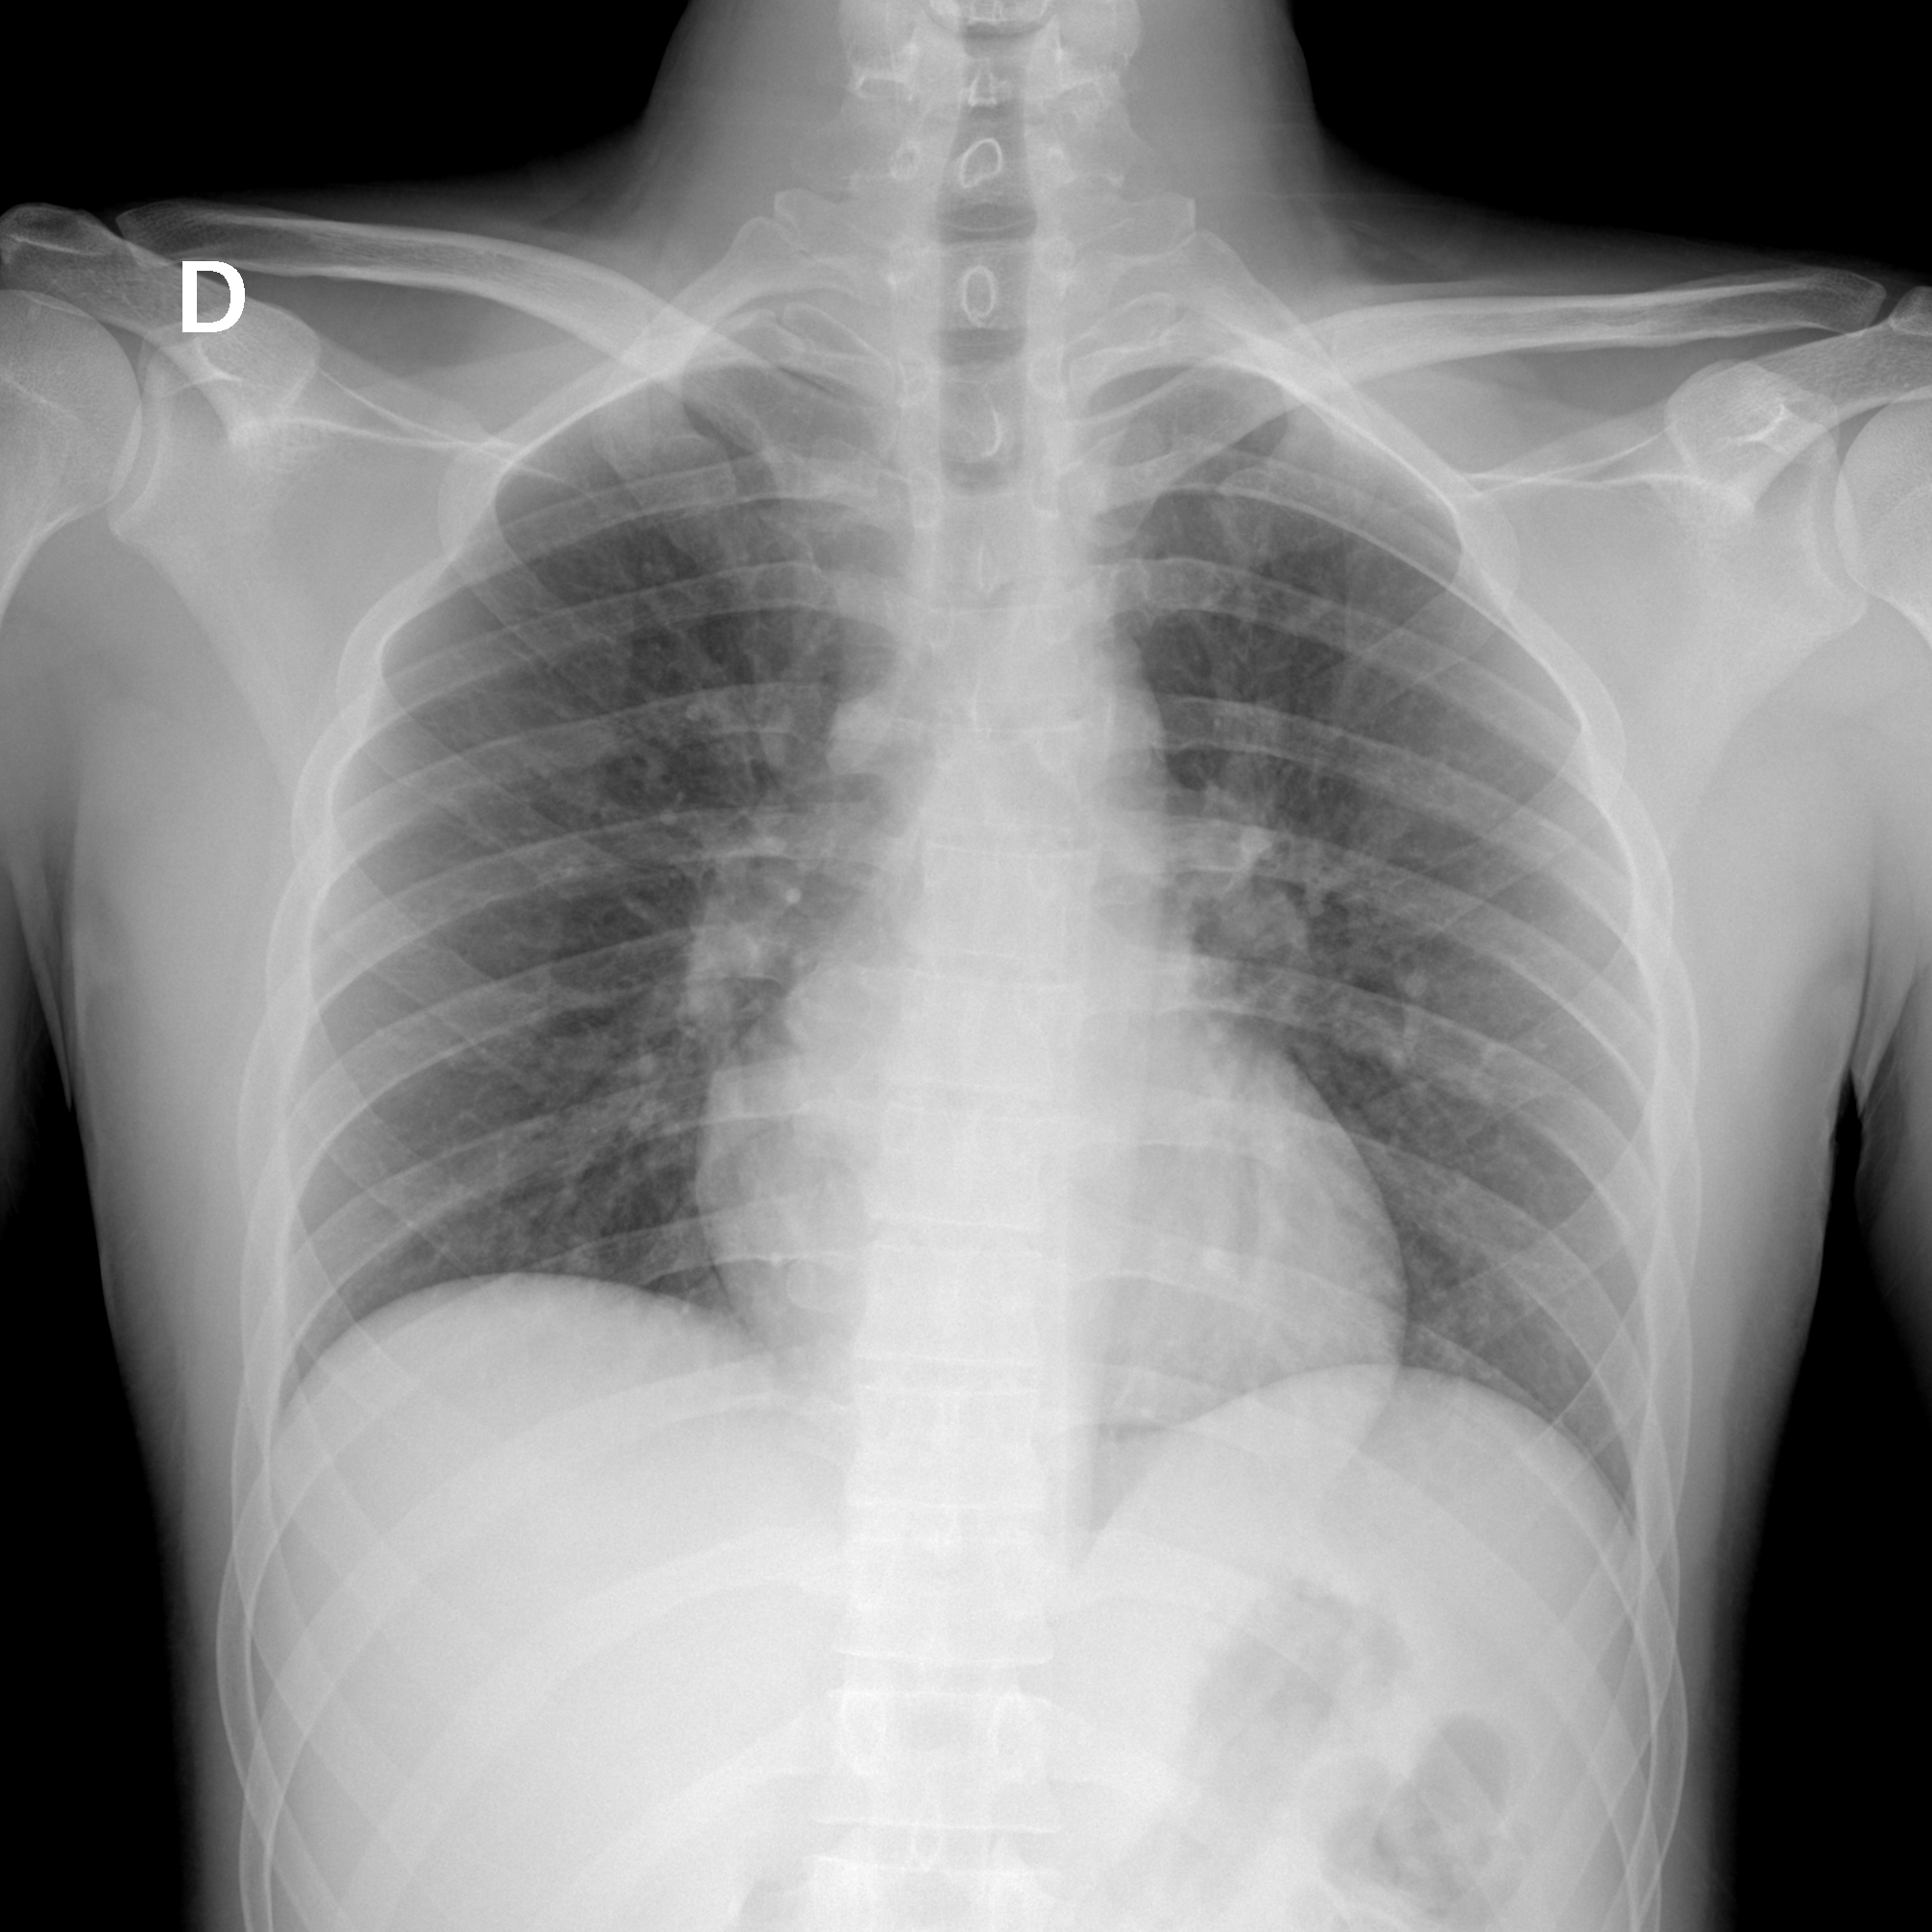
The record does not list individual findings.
Radiograph of the thorax.
LABORATORY (SARS-CoV-2, nasopharyngeal swab):
Positive.